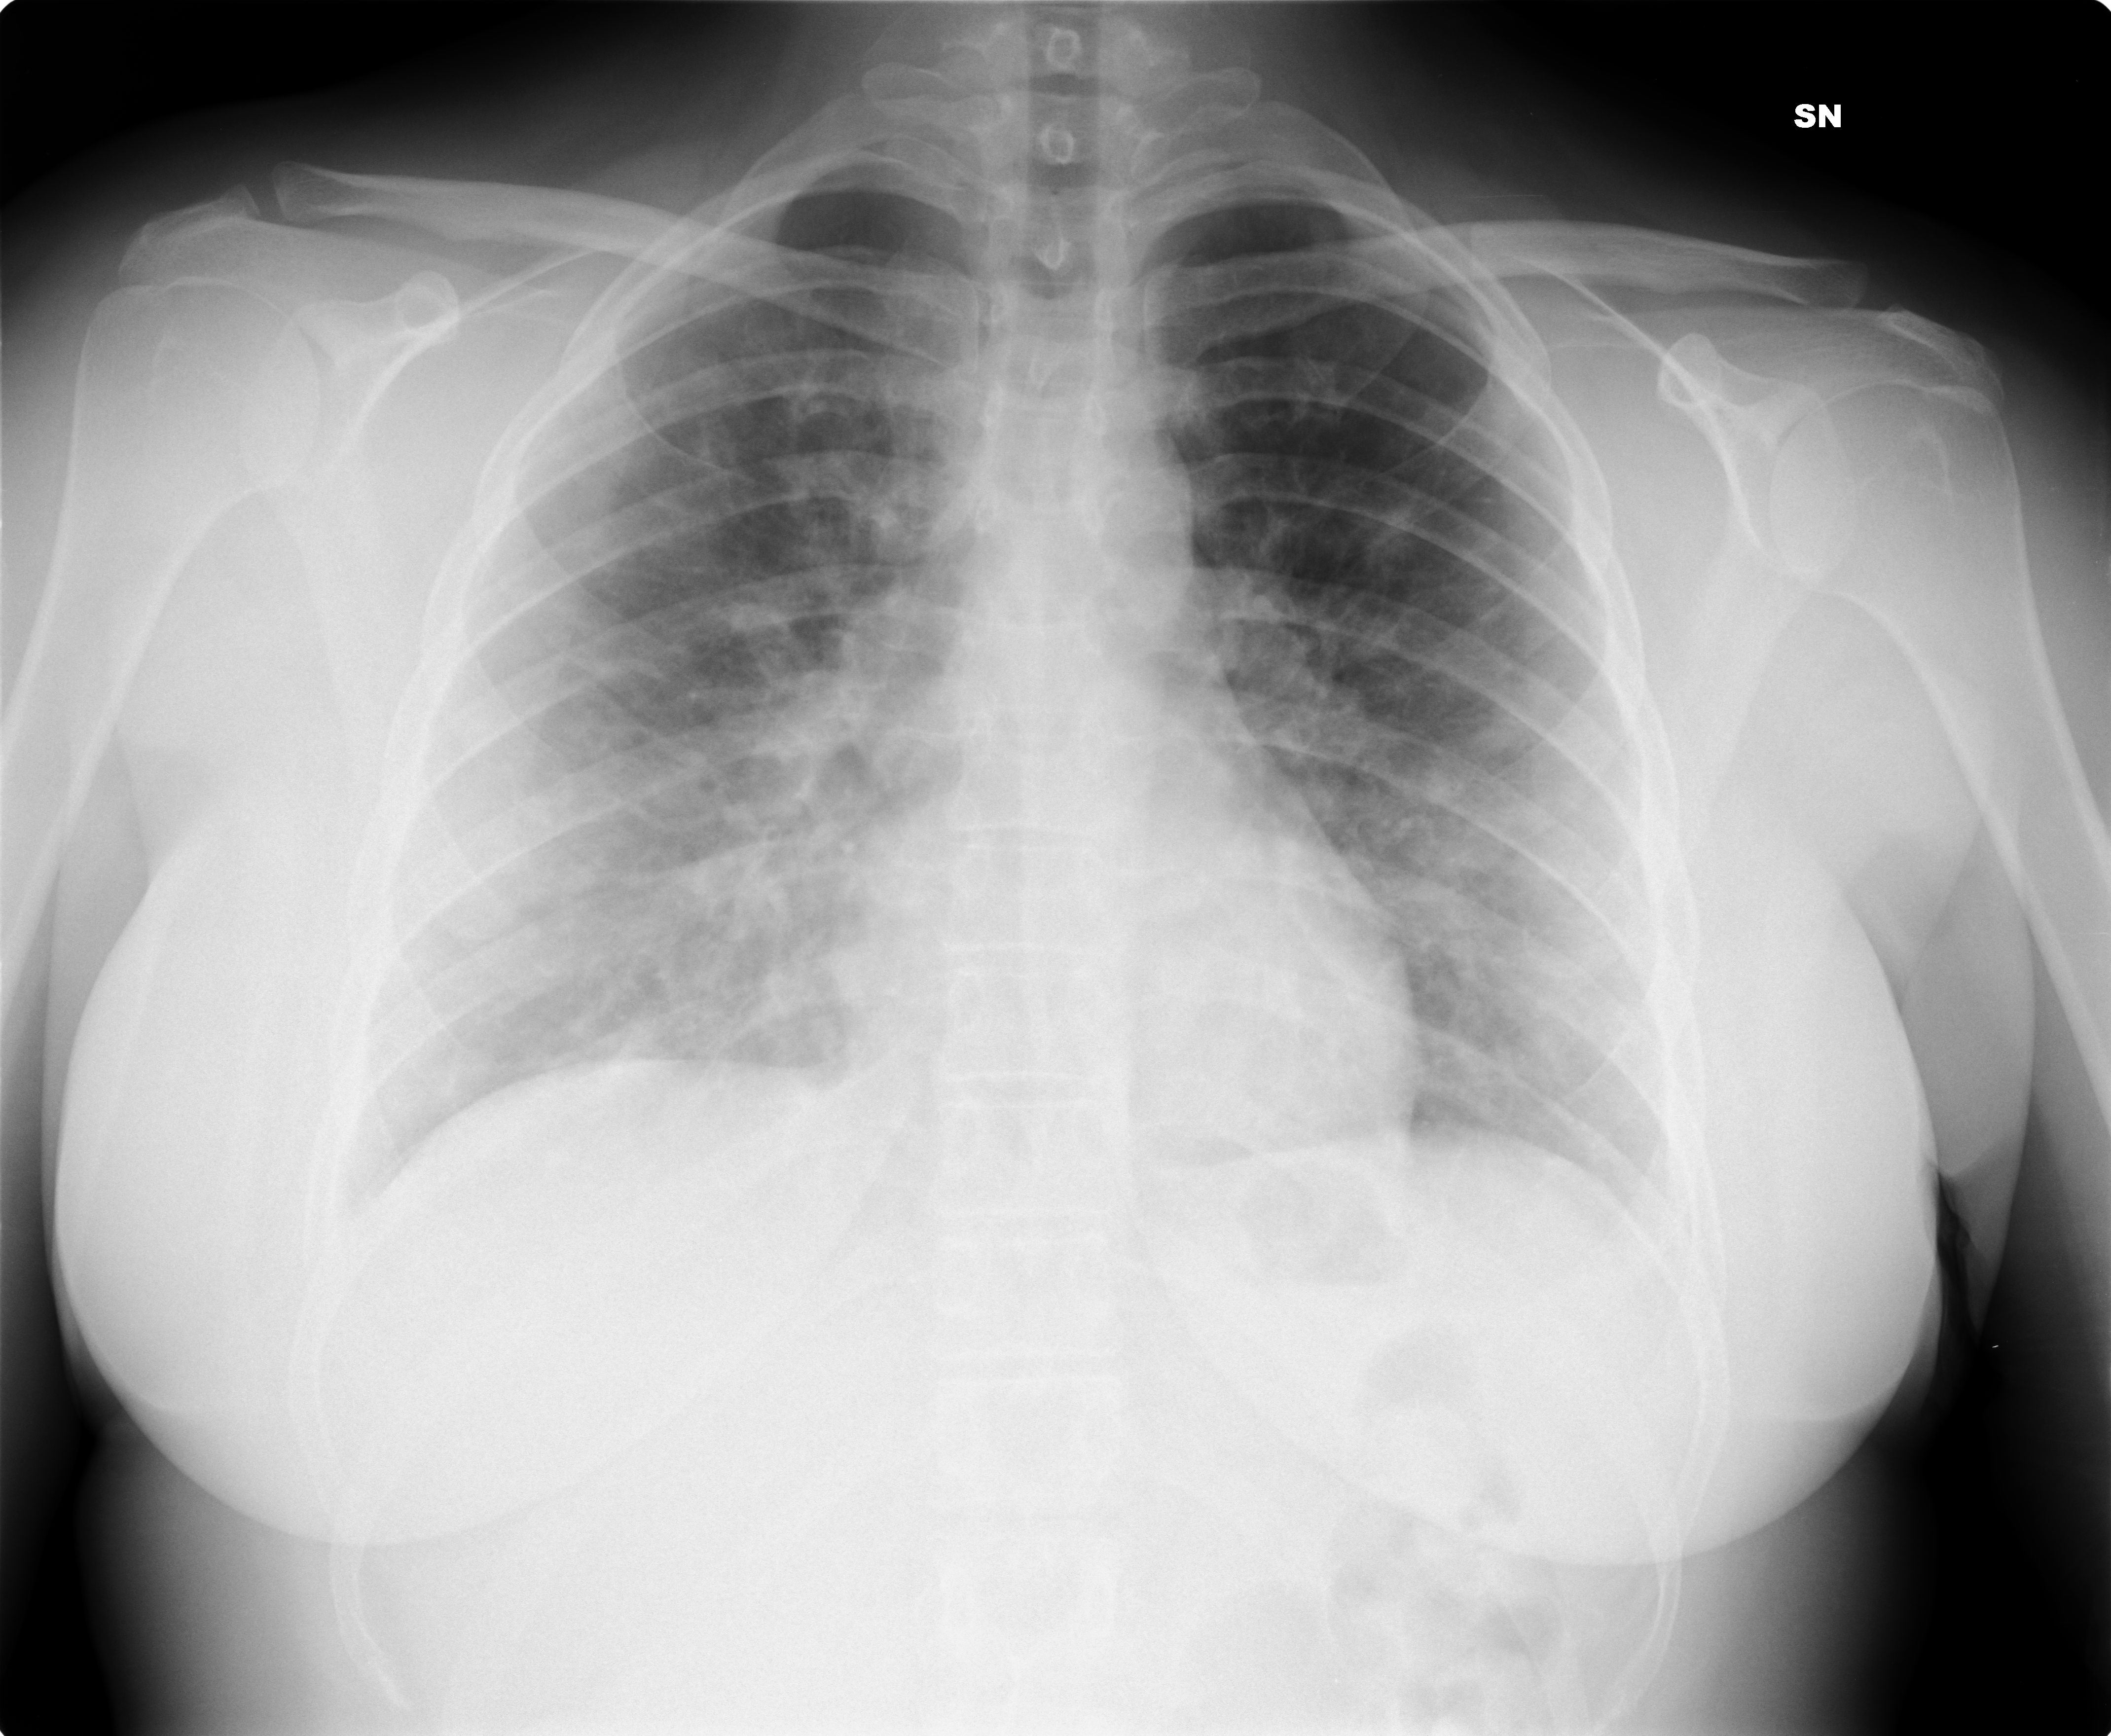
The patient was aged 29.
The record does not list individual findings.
Examination: chest radiograph
Sex: female
COVID-19 swab: positive (virus detected)
Radiologist review: radiological finding recorded